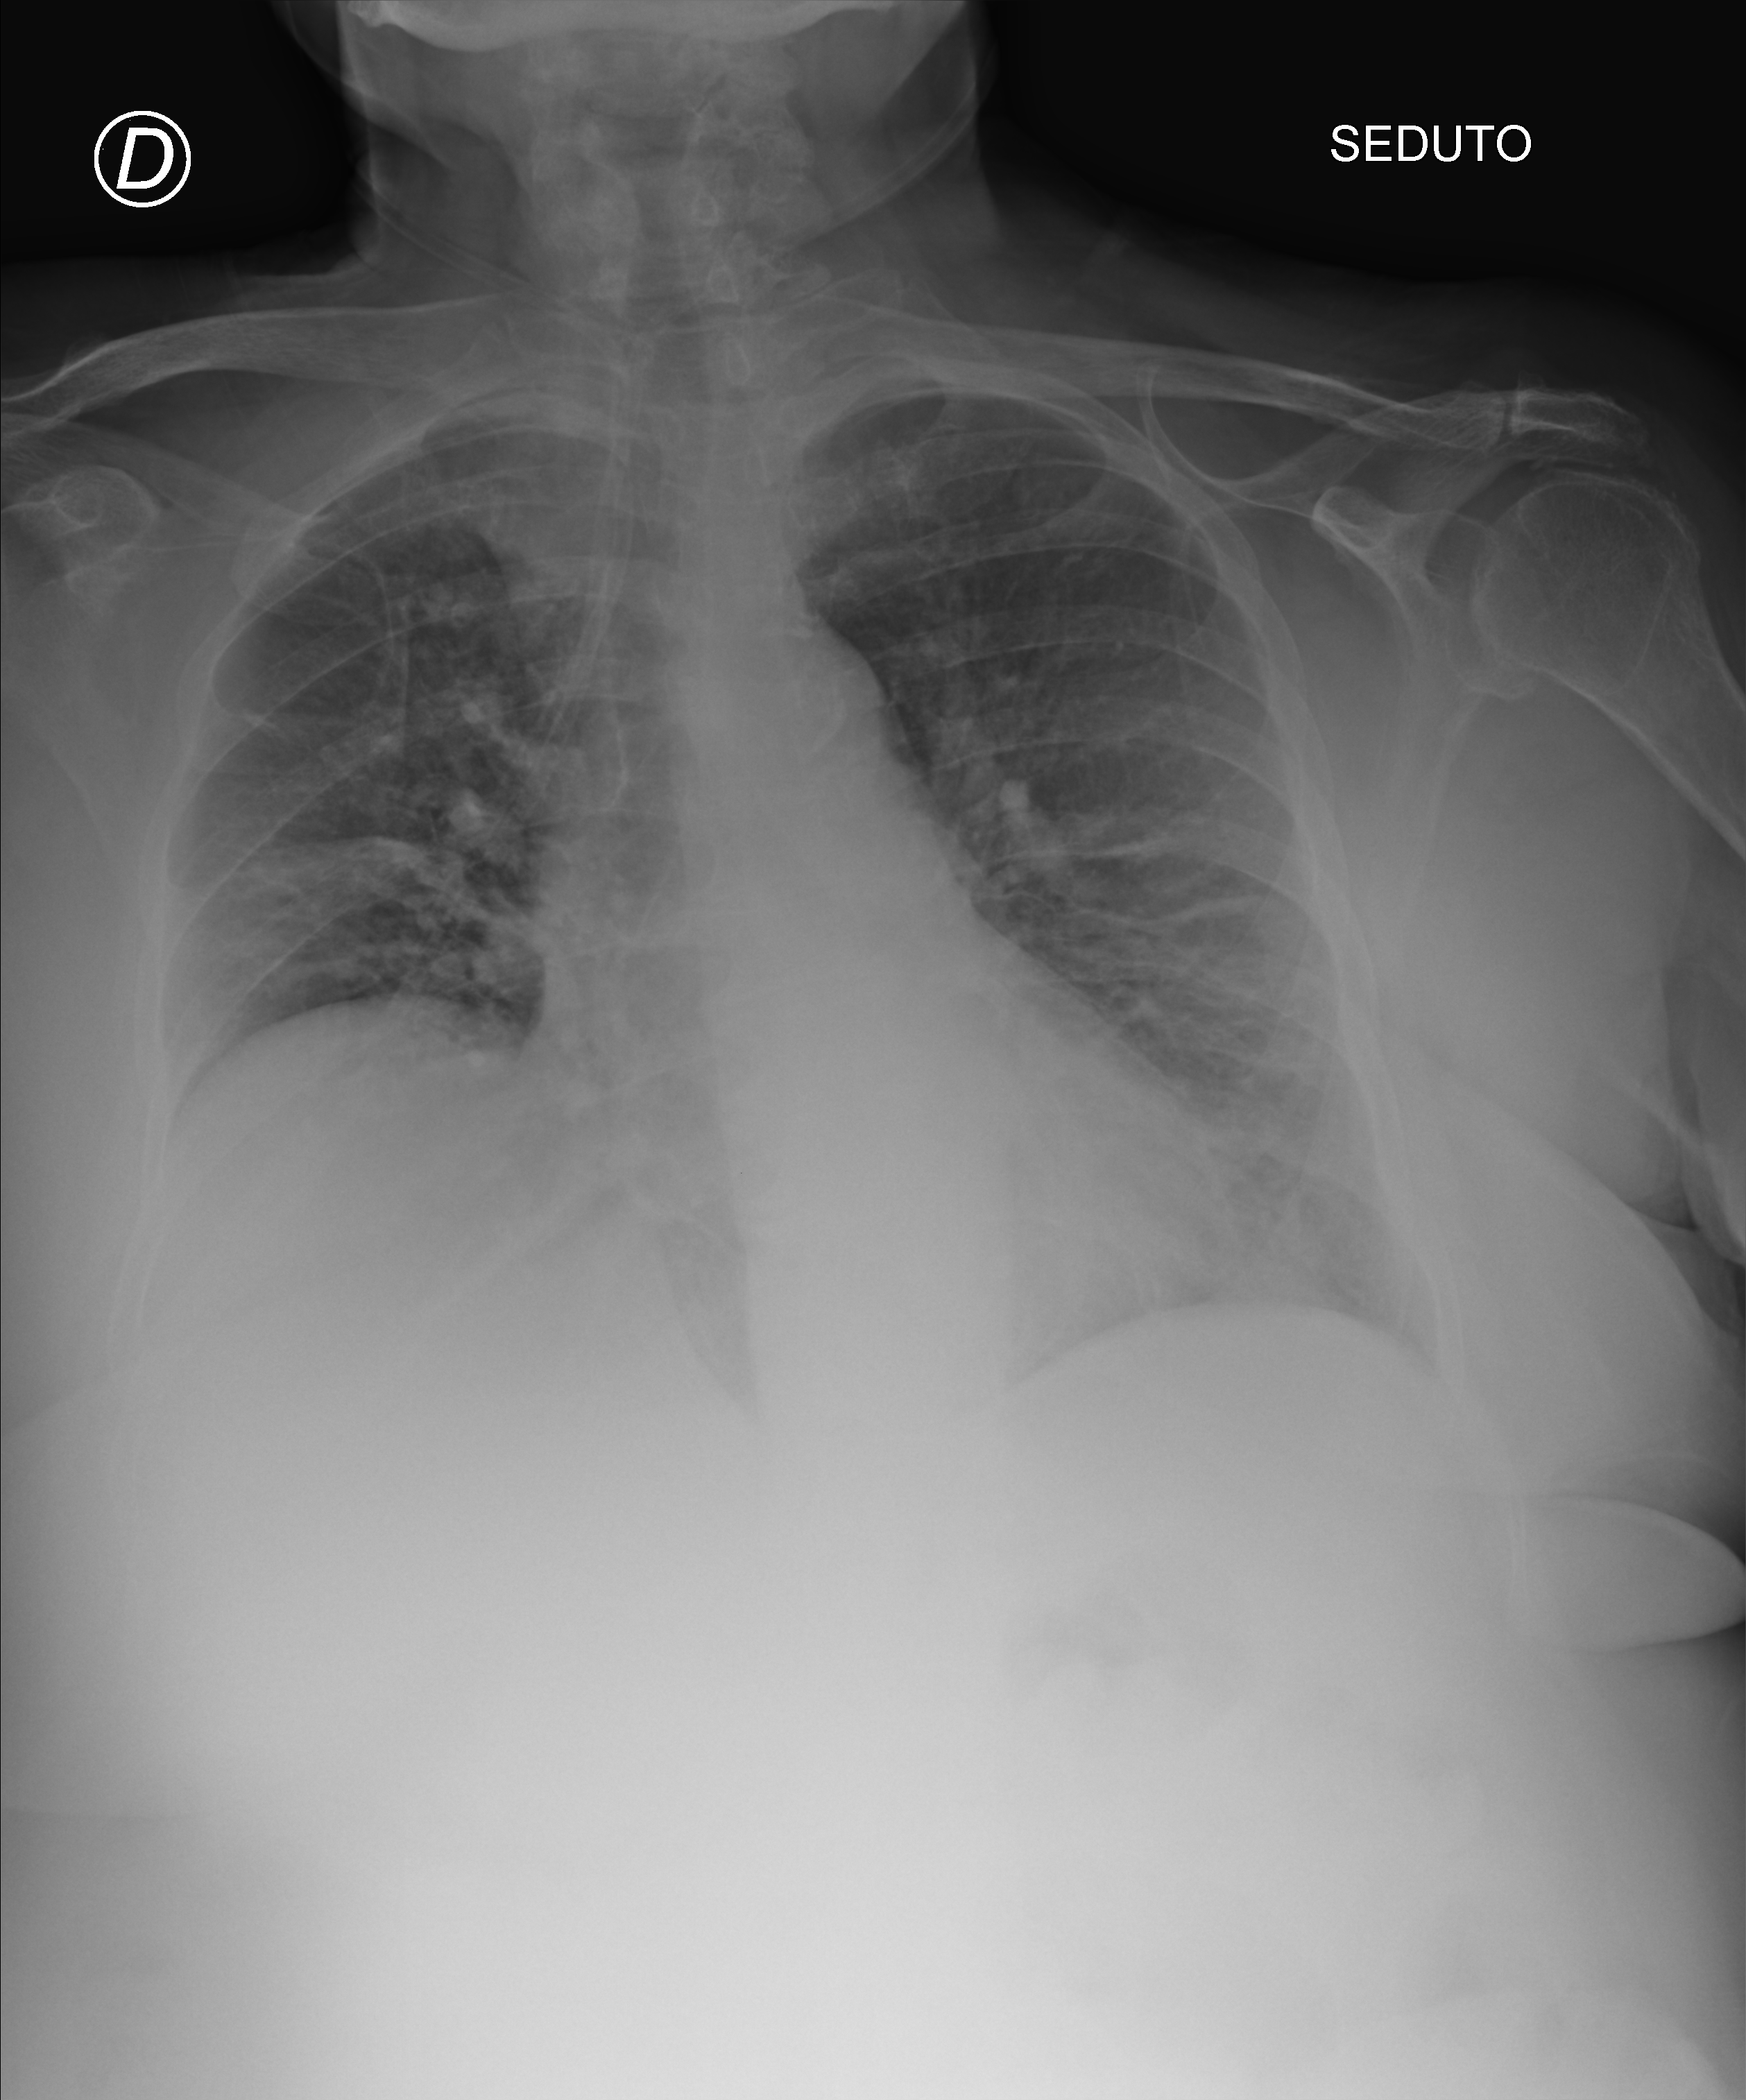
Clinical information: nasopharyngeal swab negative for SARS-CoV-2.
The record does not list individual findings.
{"exam": "chest radiograph", "projection": "AP (anteroposterior)", "recorded_assessment": "abnormal (finding recorded)"}